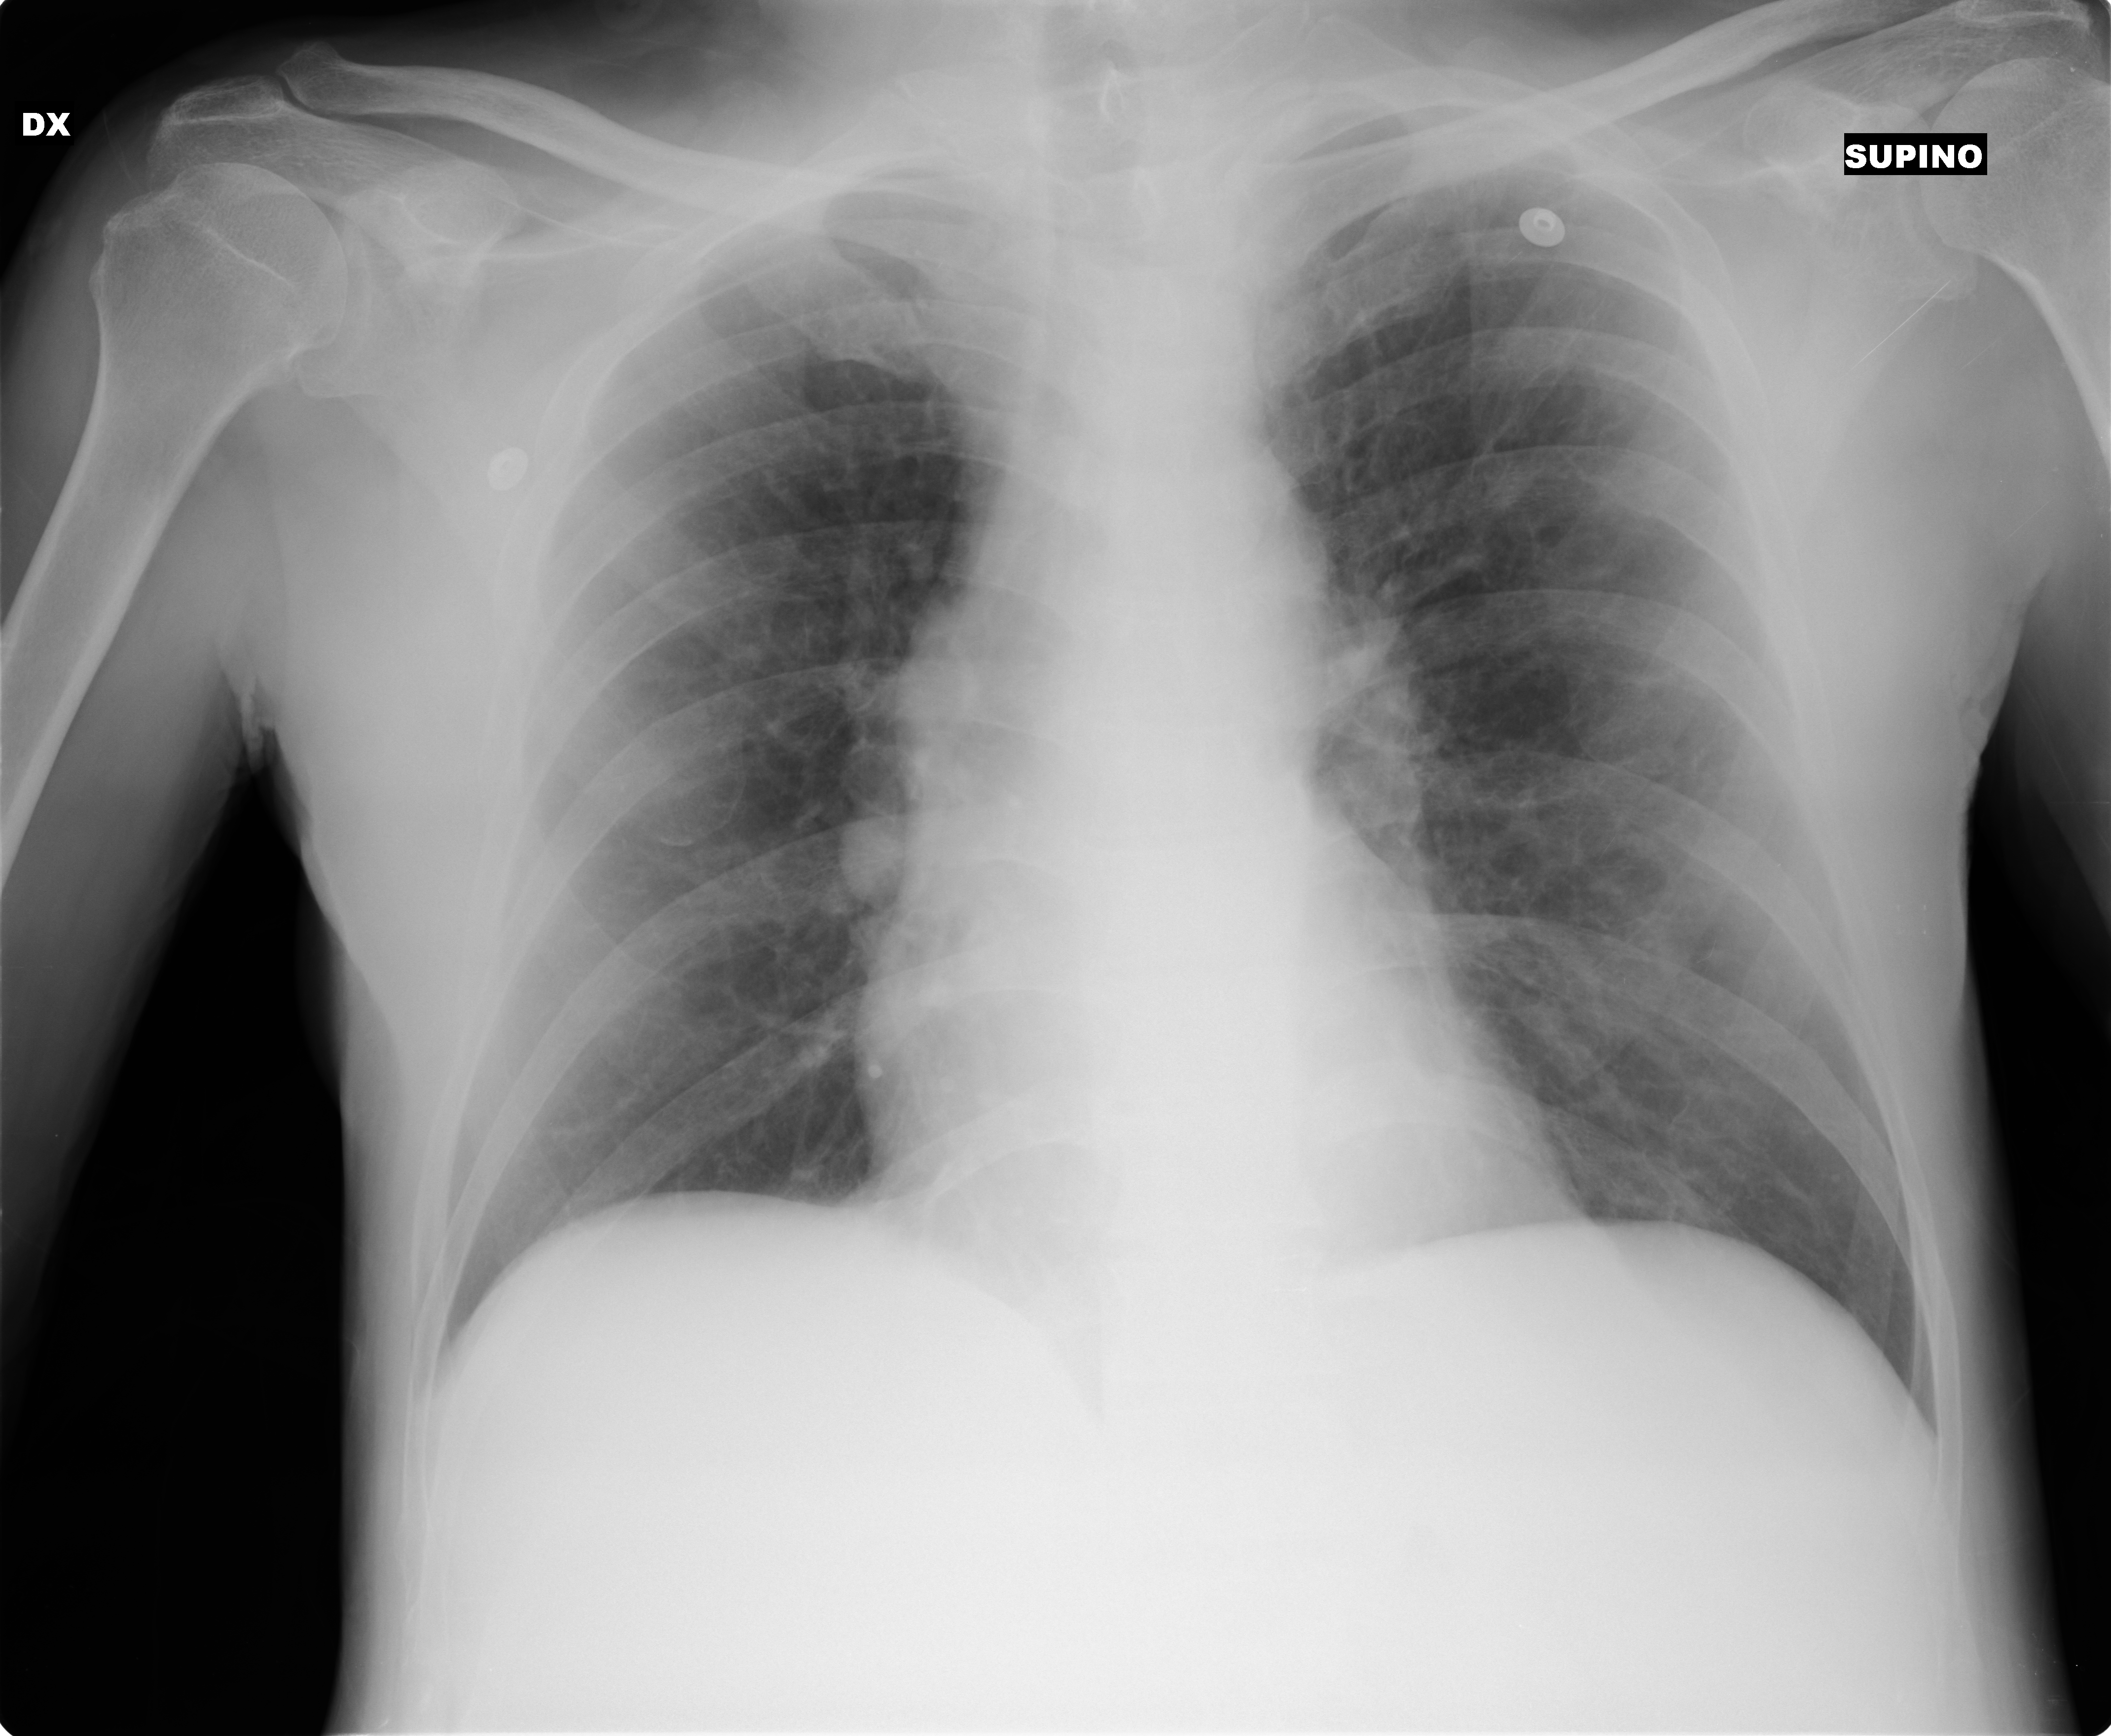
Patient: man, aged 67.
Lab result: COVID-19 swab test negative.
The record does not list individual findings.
Chest X-ray (CXR).
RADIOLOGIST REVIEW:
Abnormal (finding recorded).